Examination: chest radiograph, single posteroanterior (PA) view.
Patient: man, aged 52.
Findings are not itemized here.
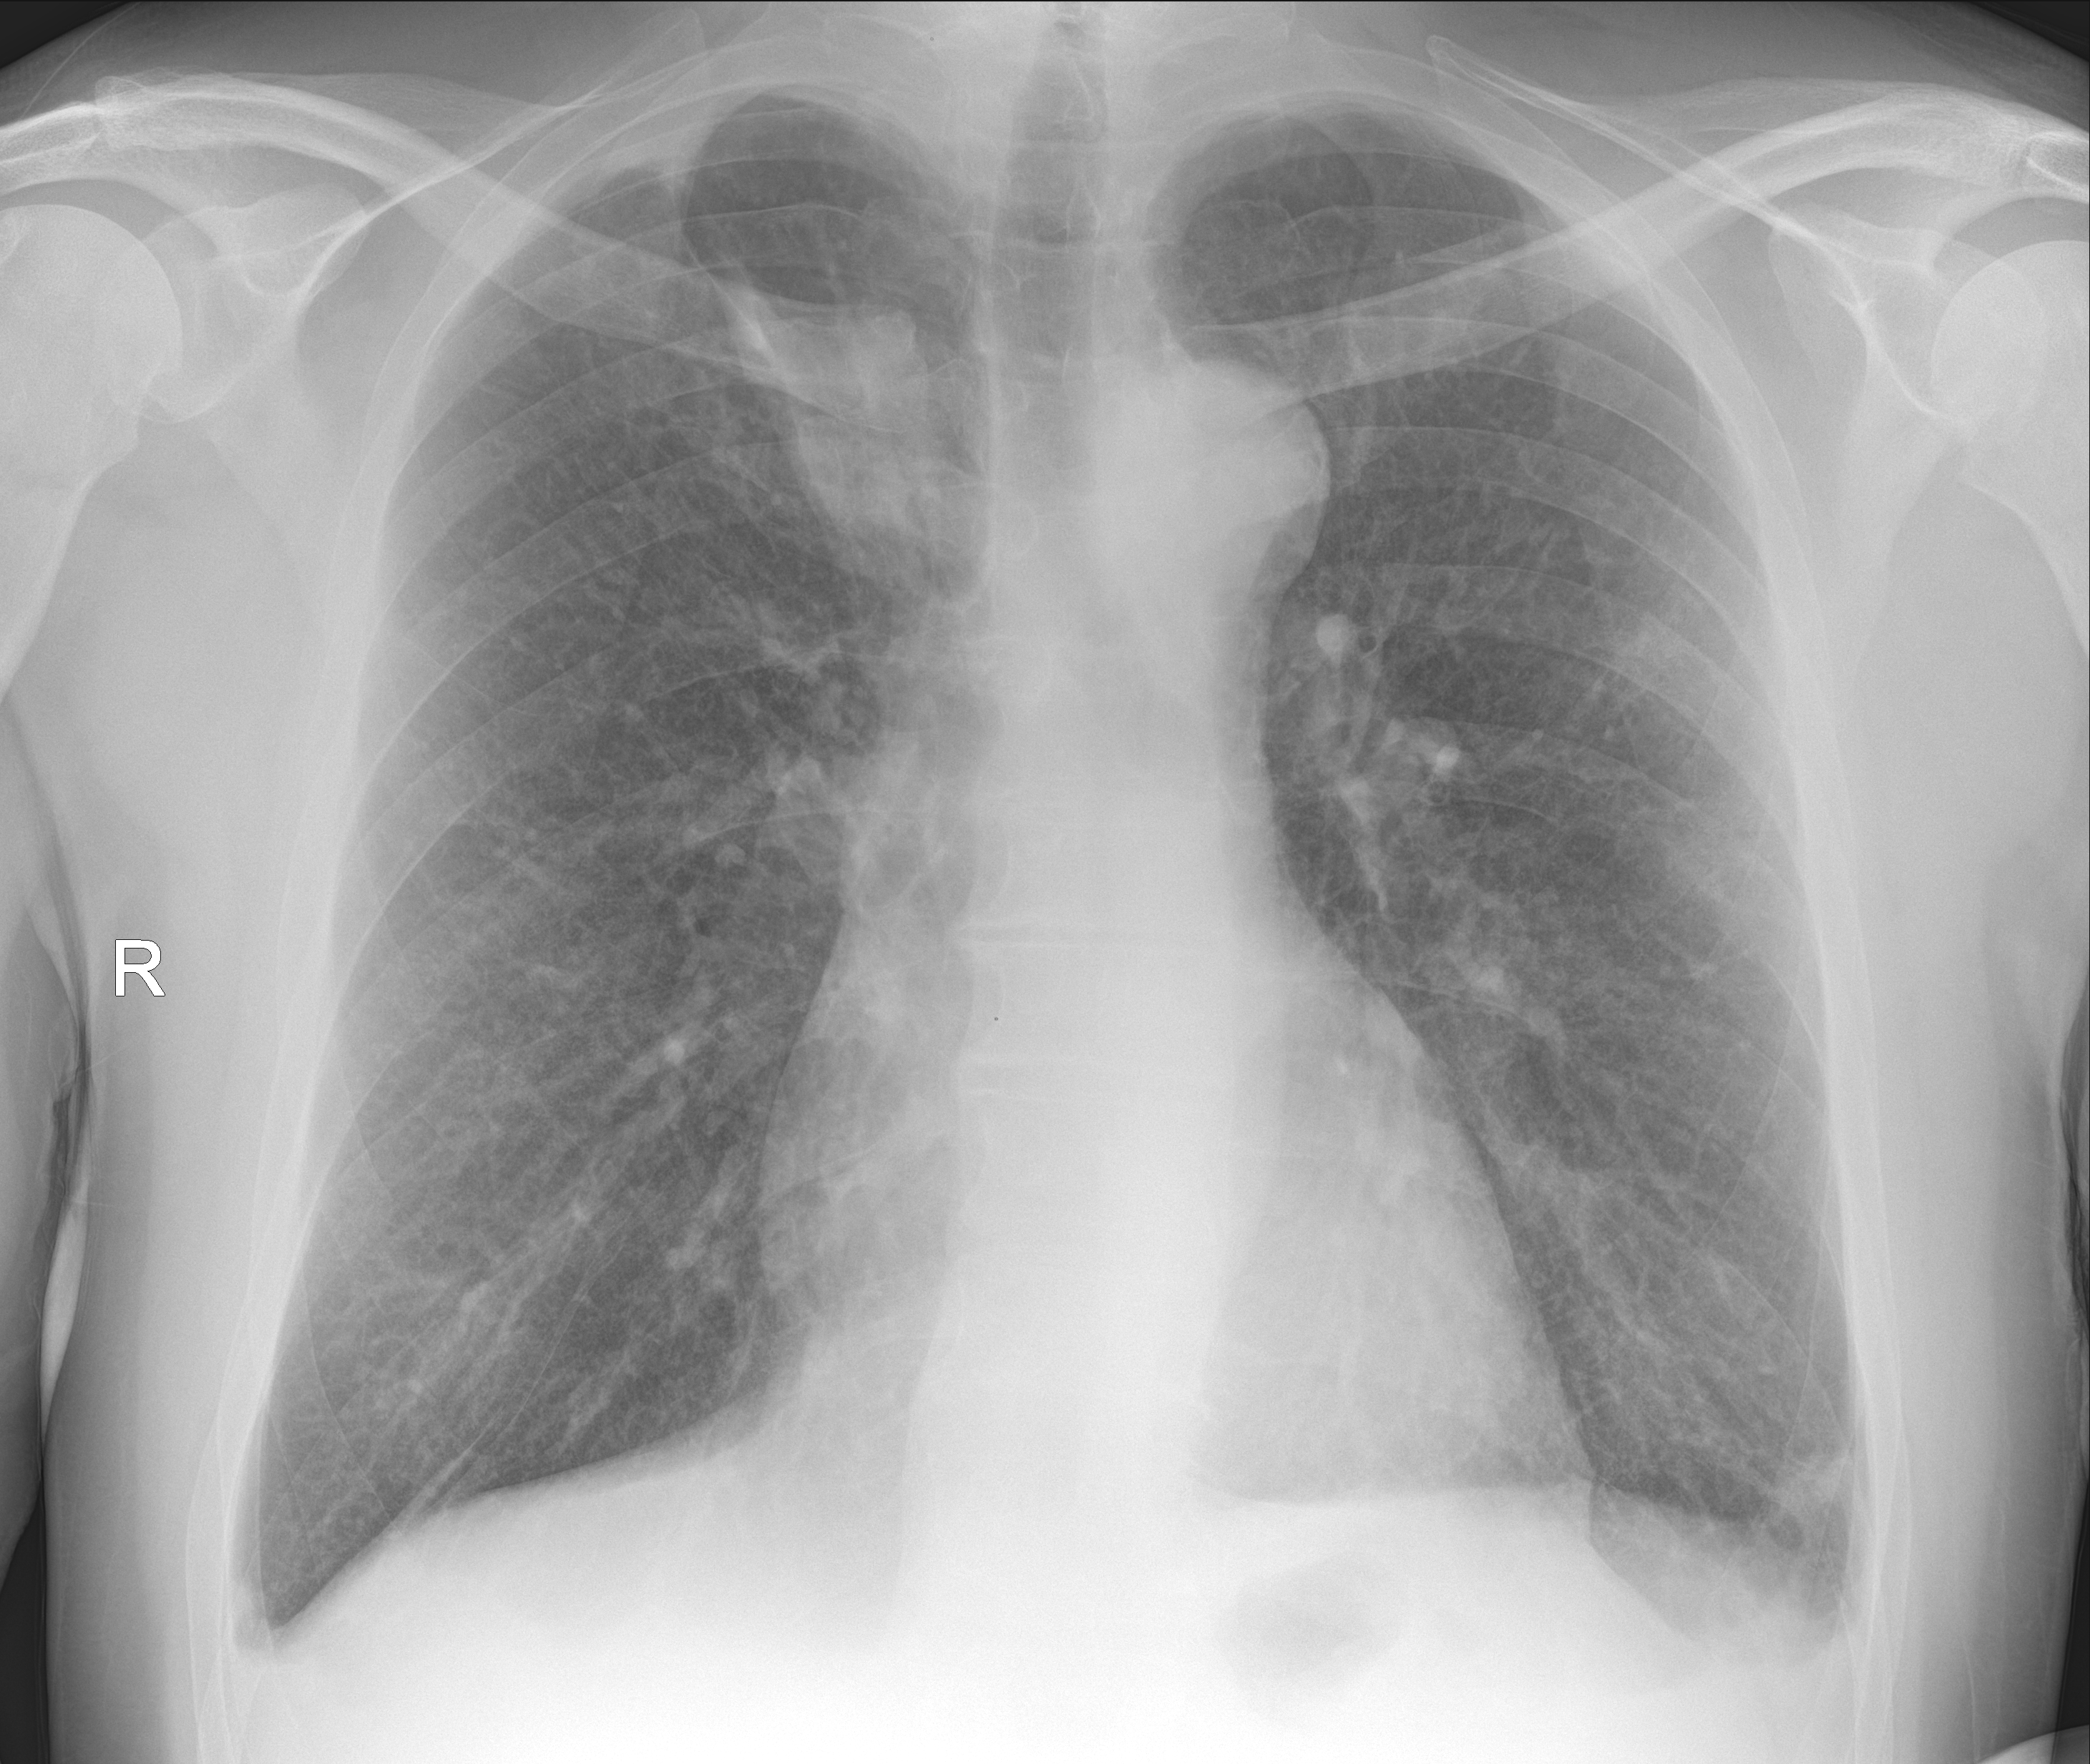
SARS-CoV-2 swab:
Positive.